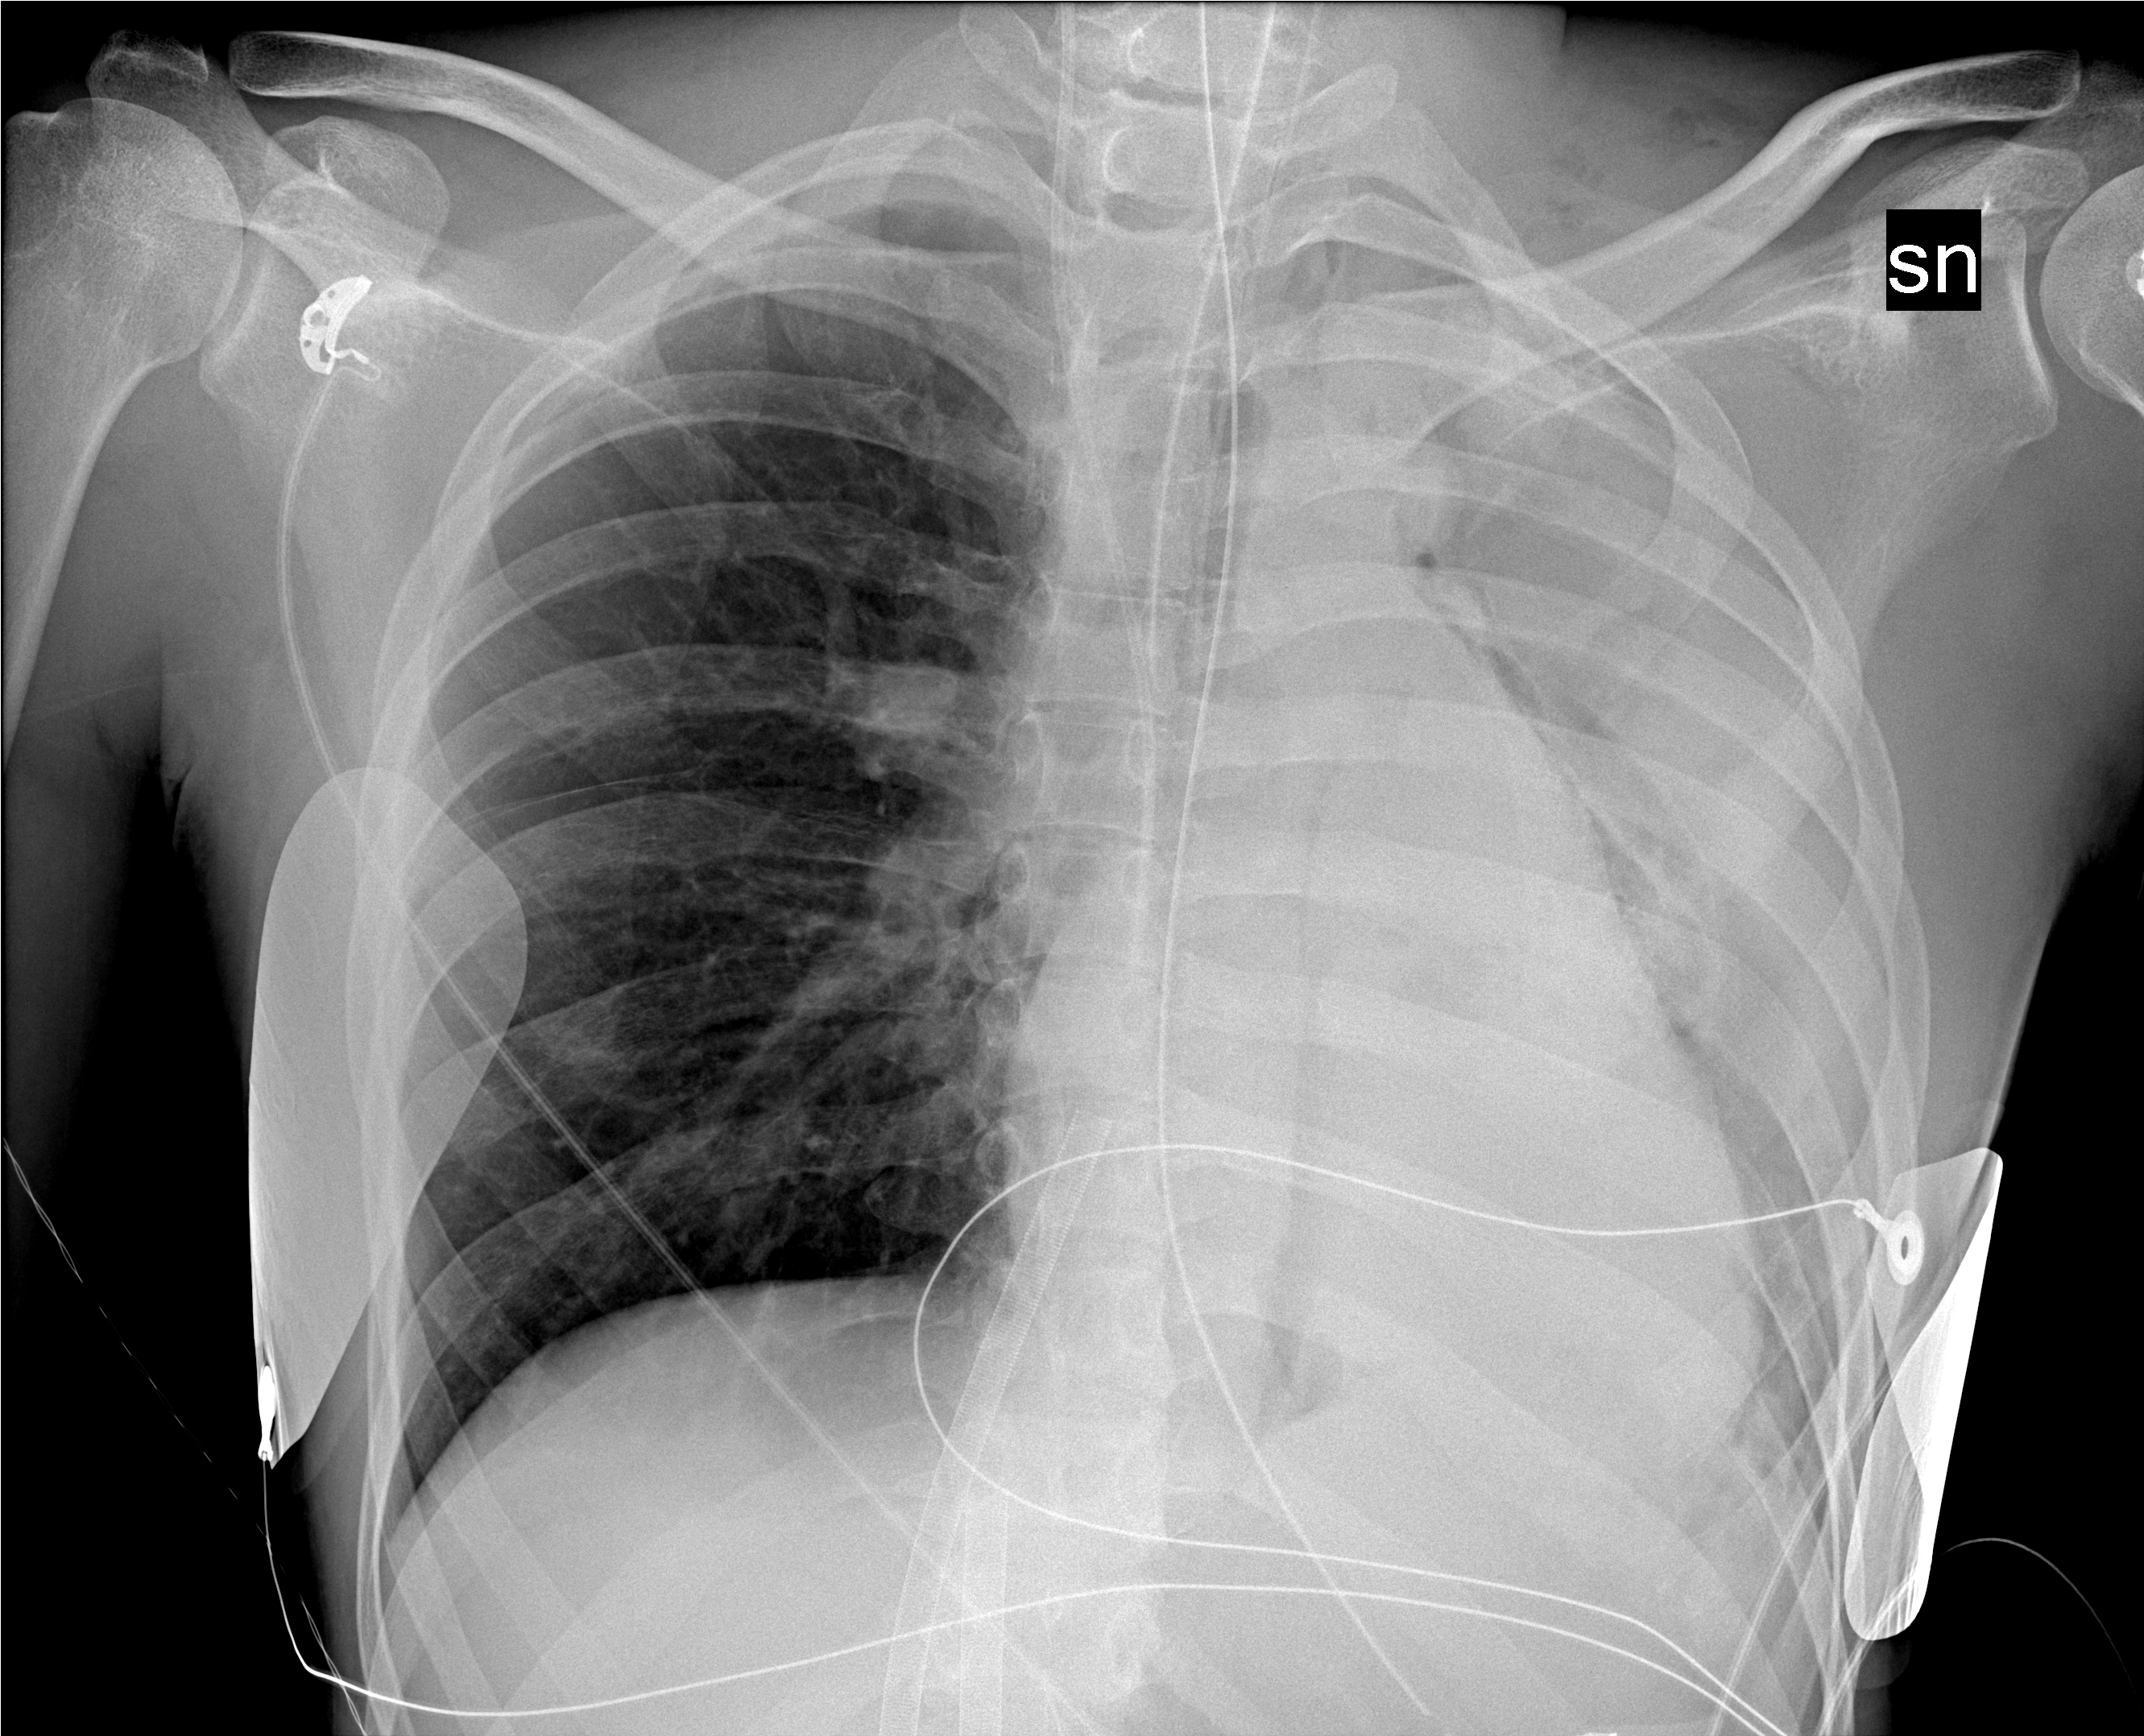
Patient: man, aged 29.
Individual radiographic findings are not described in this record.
Plain film of the chest.
LABORATORY (SARS-CoV-2, nasopharyngeal swab):
Positive (virus detected).
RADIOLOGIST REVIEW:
Radiological finding recorded.